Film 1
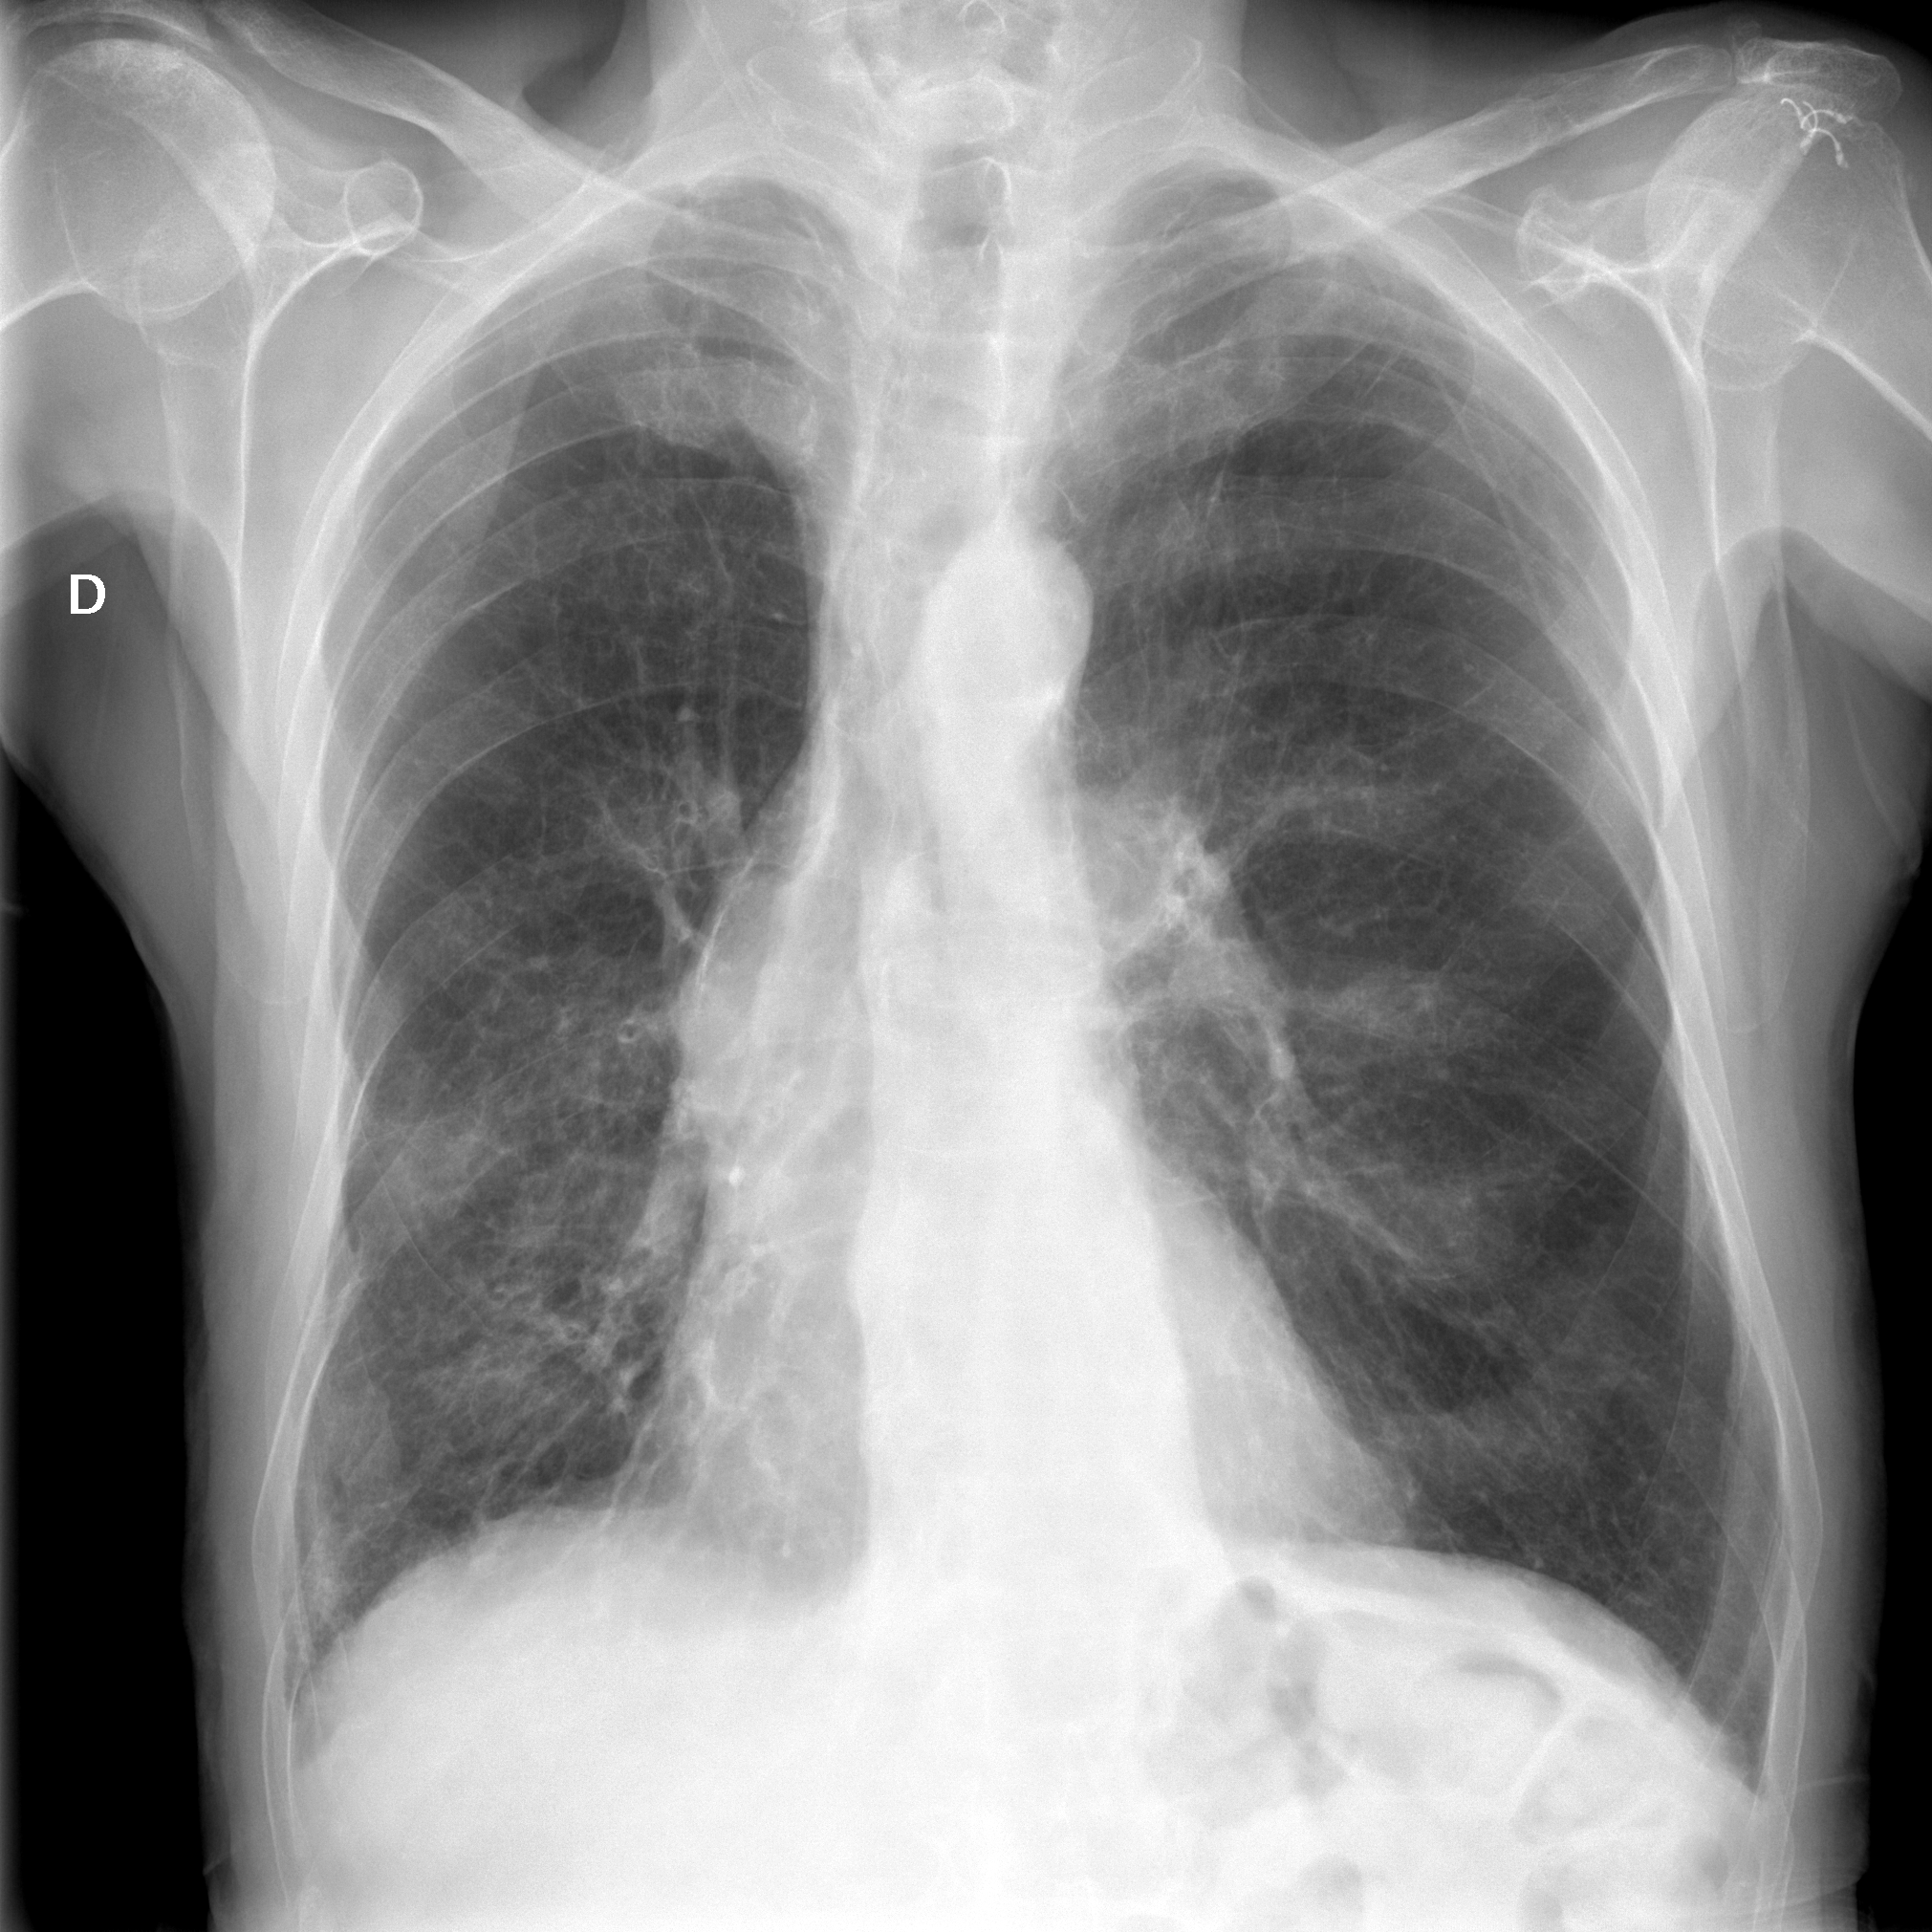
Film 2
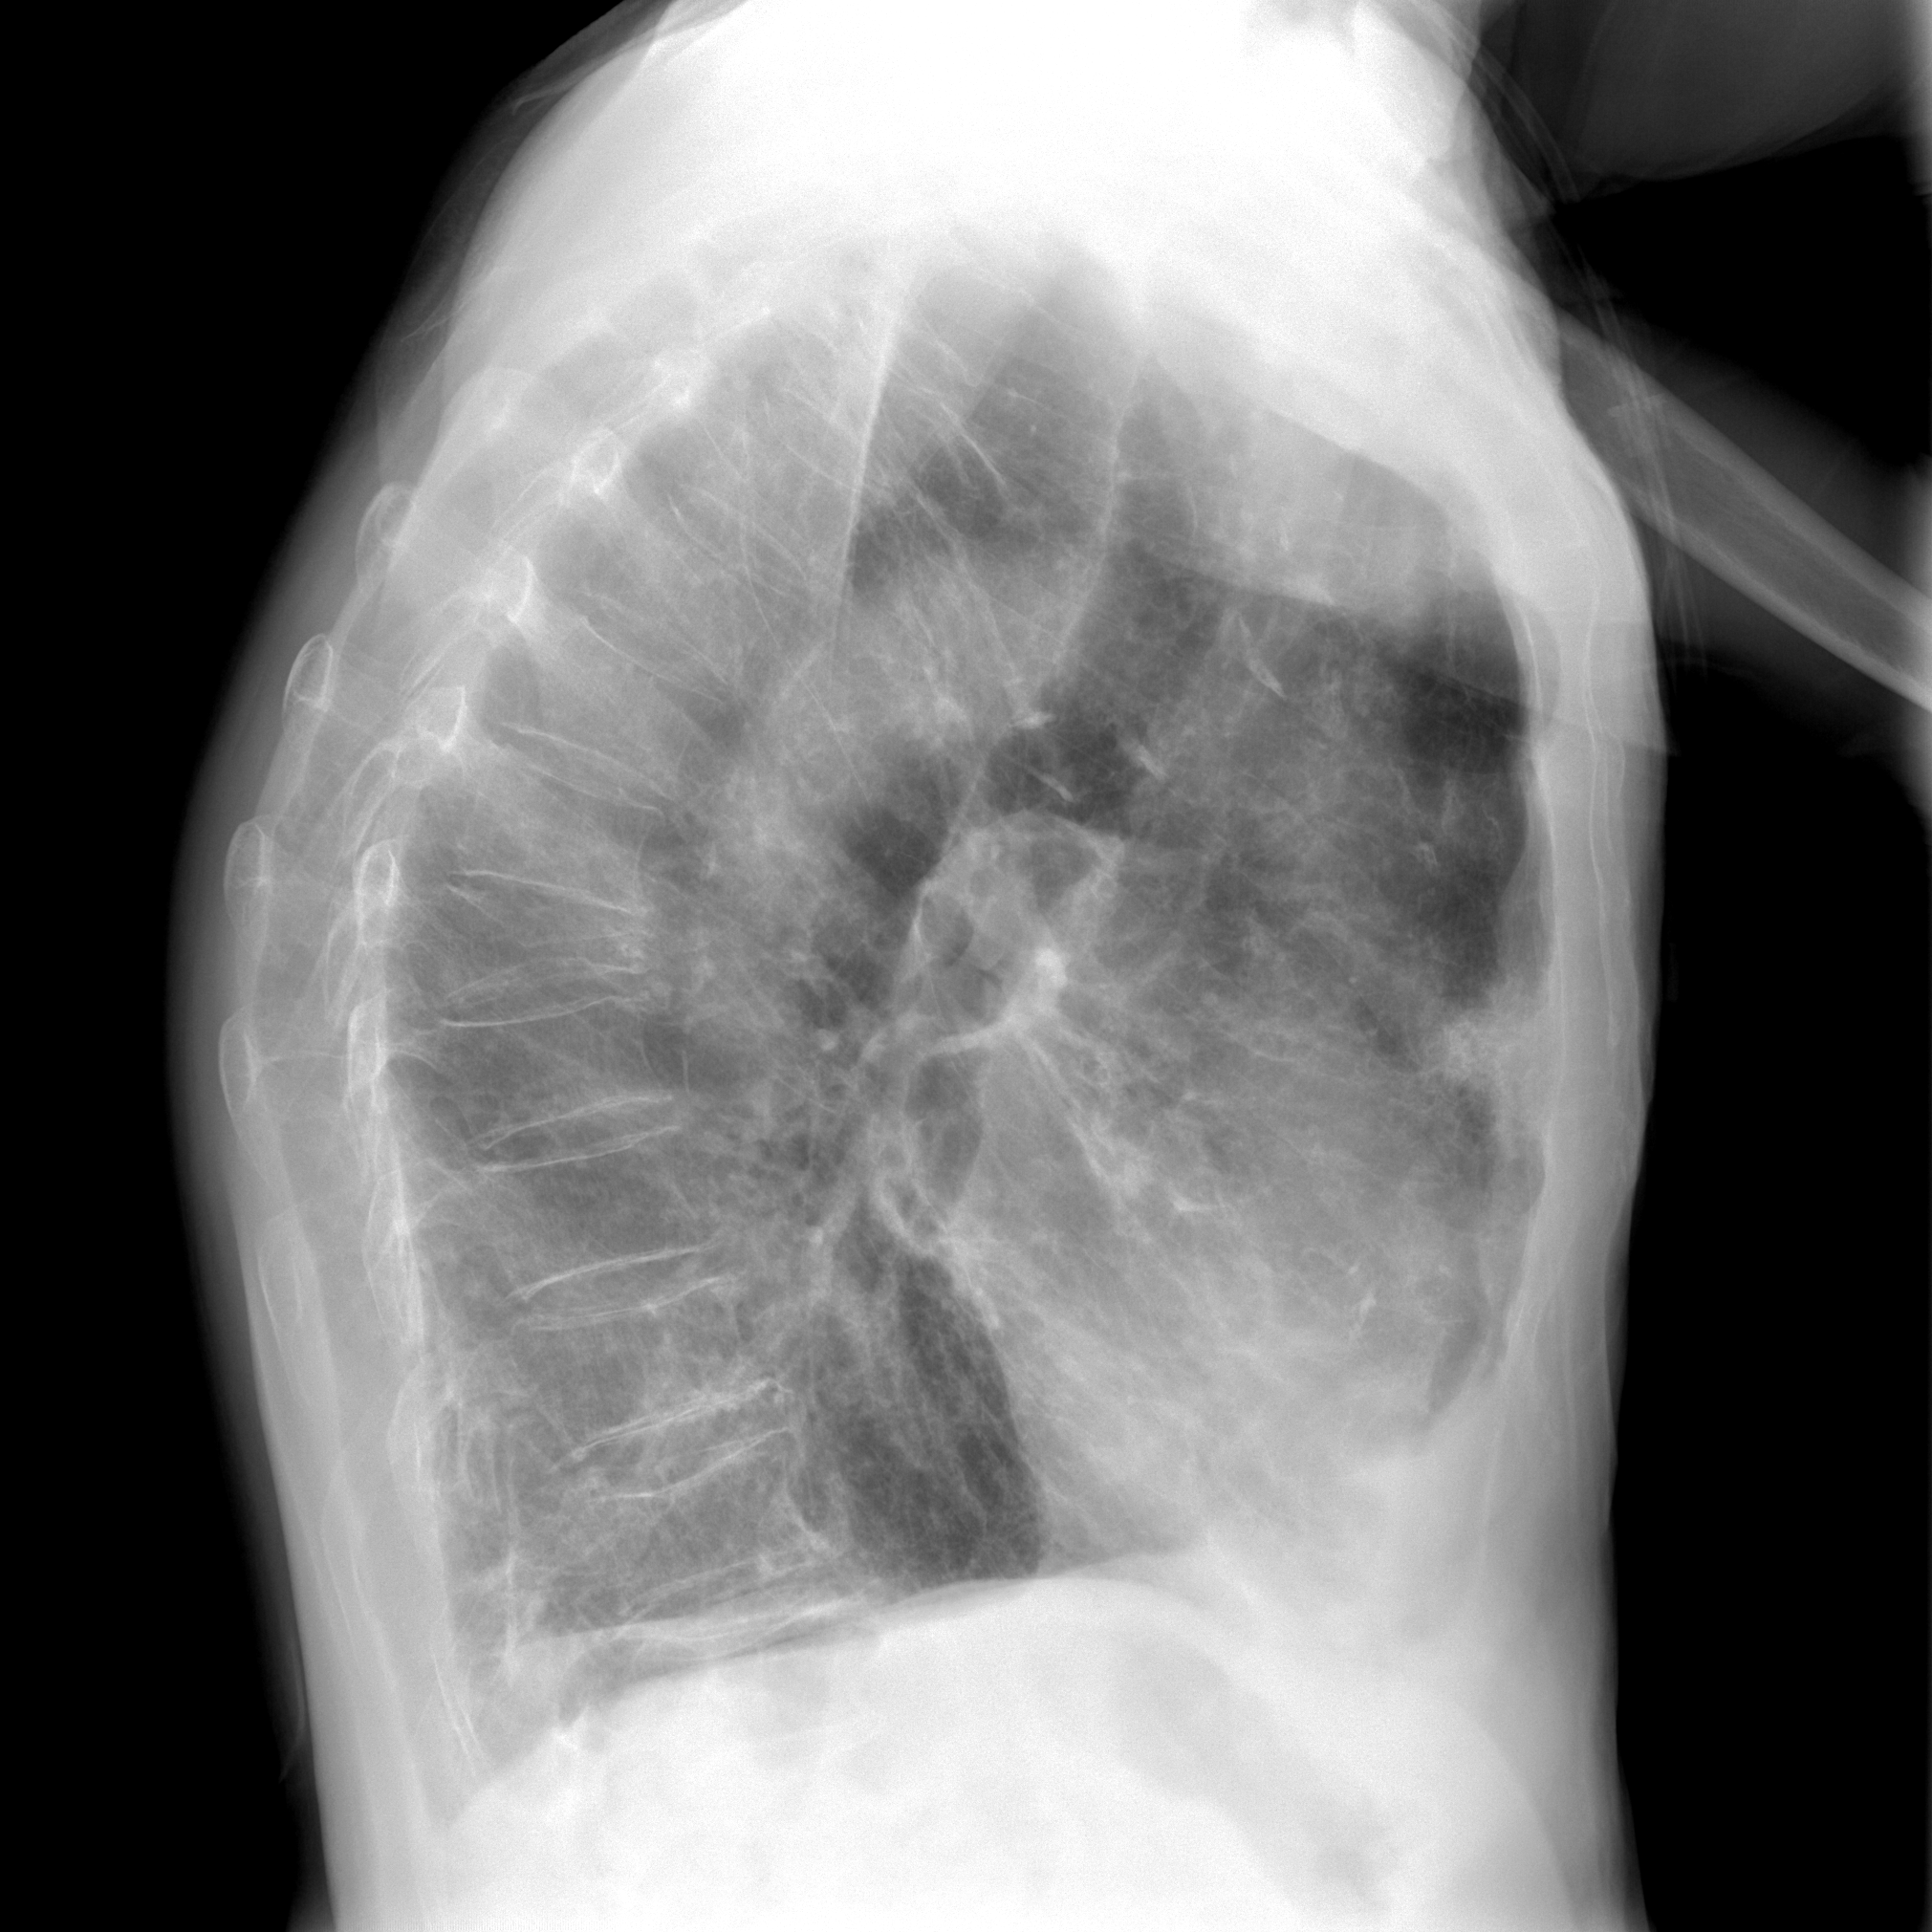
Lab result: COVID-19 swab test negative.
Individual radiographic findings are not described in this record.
Chest radiographs from one examination: PA (Film 1), lateral (Film 2).
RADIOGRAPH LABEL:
Abnormal finding present.